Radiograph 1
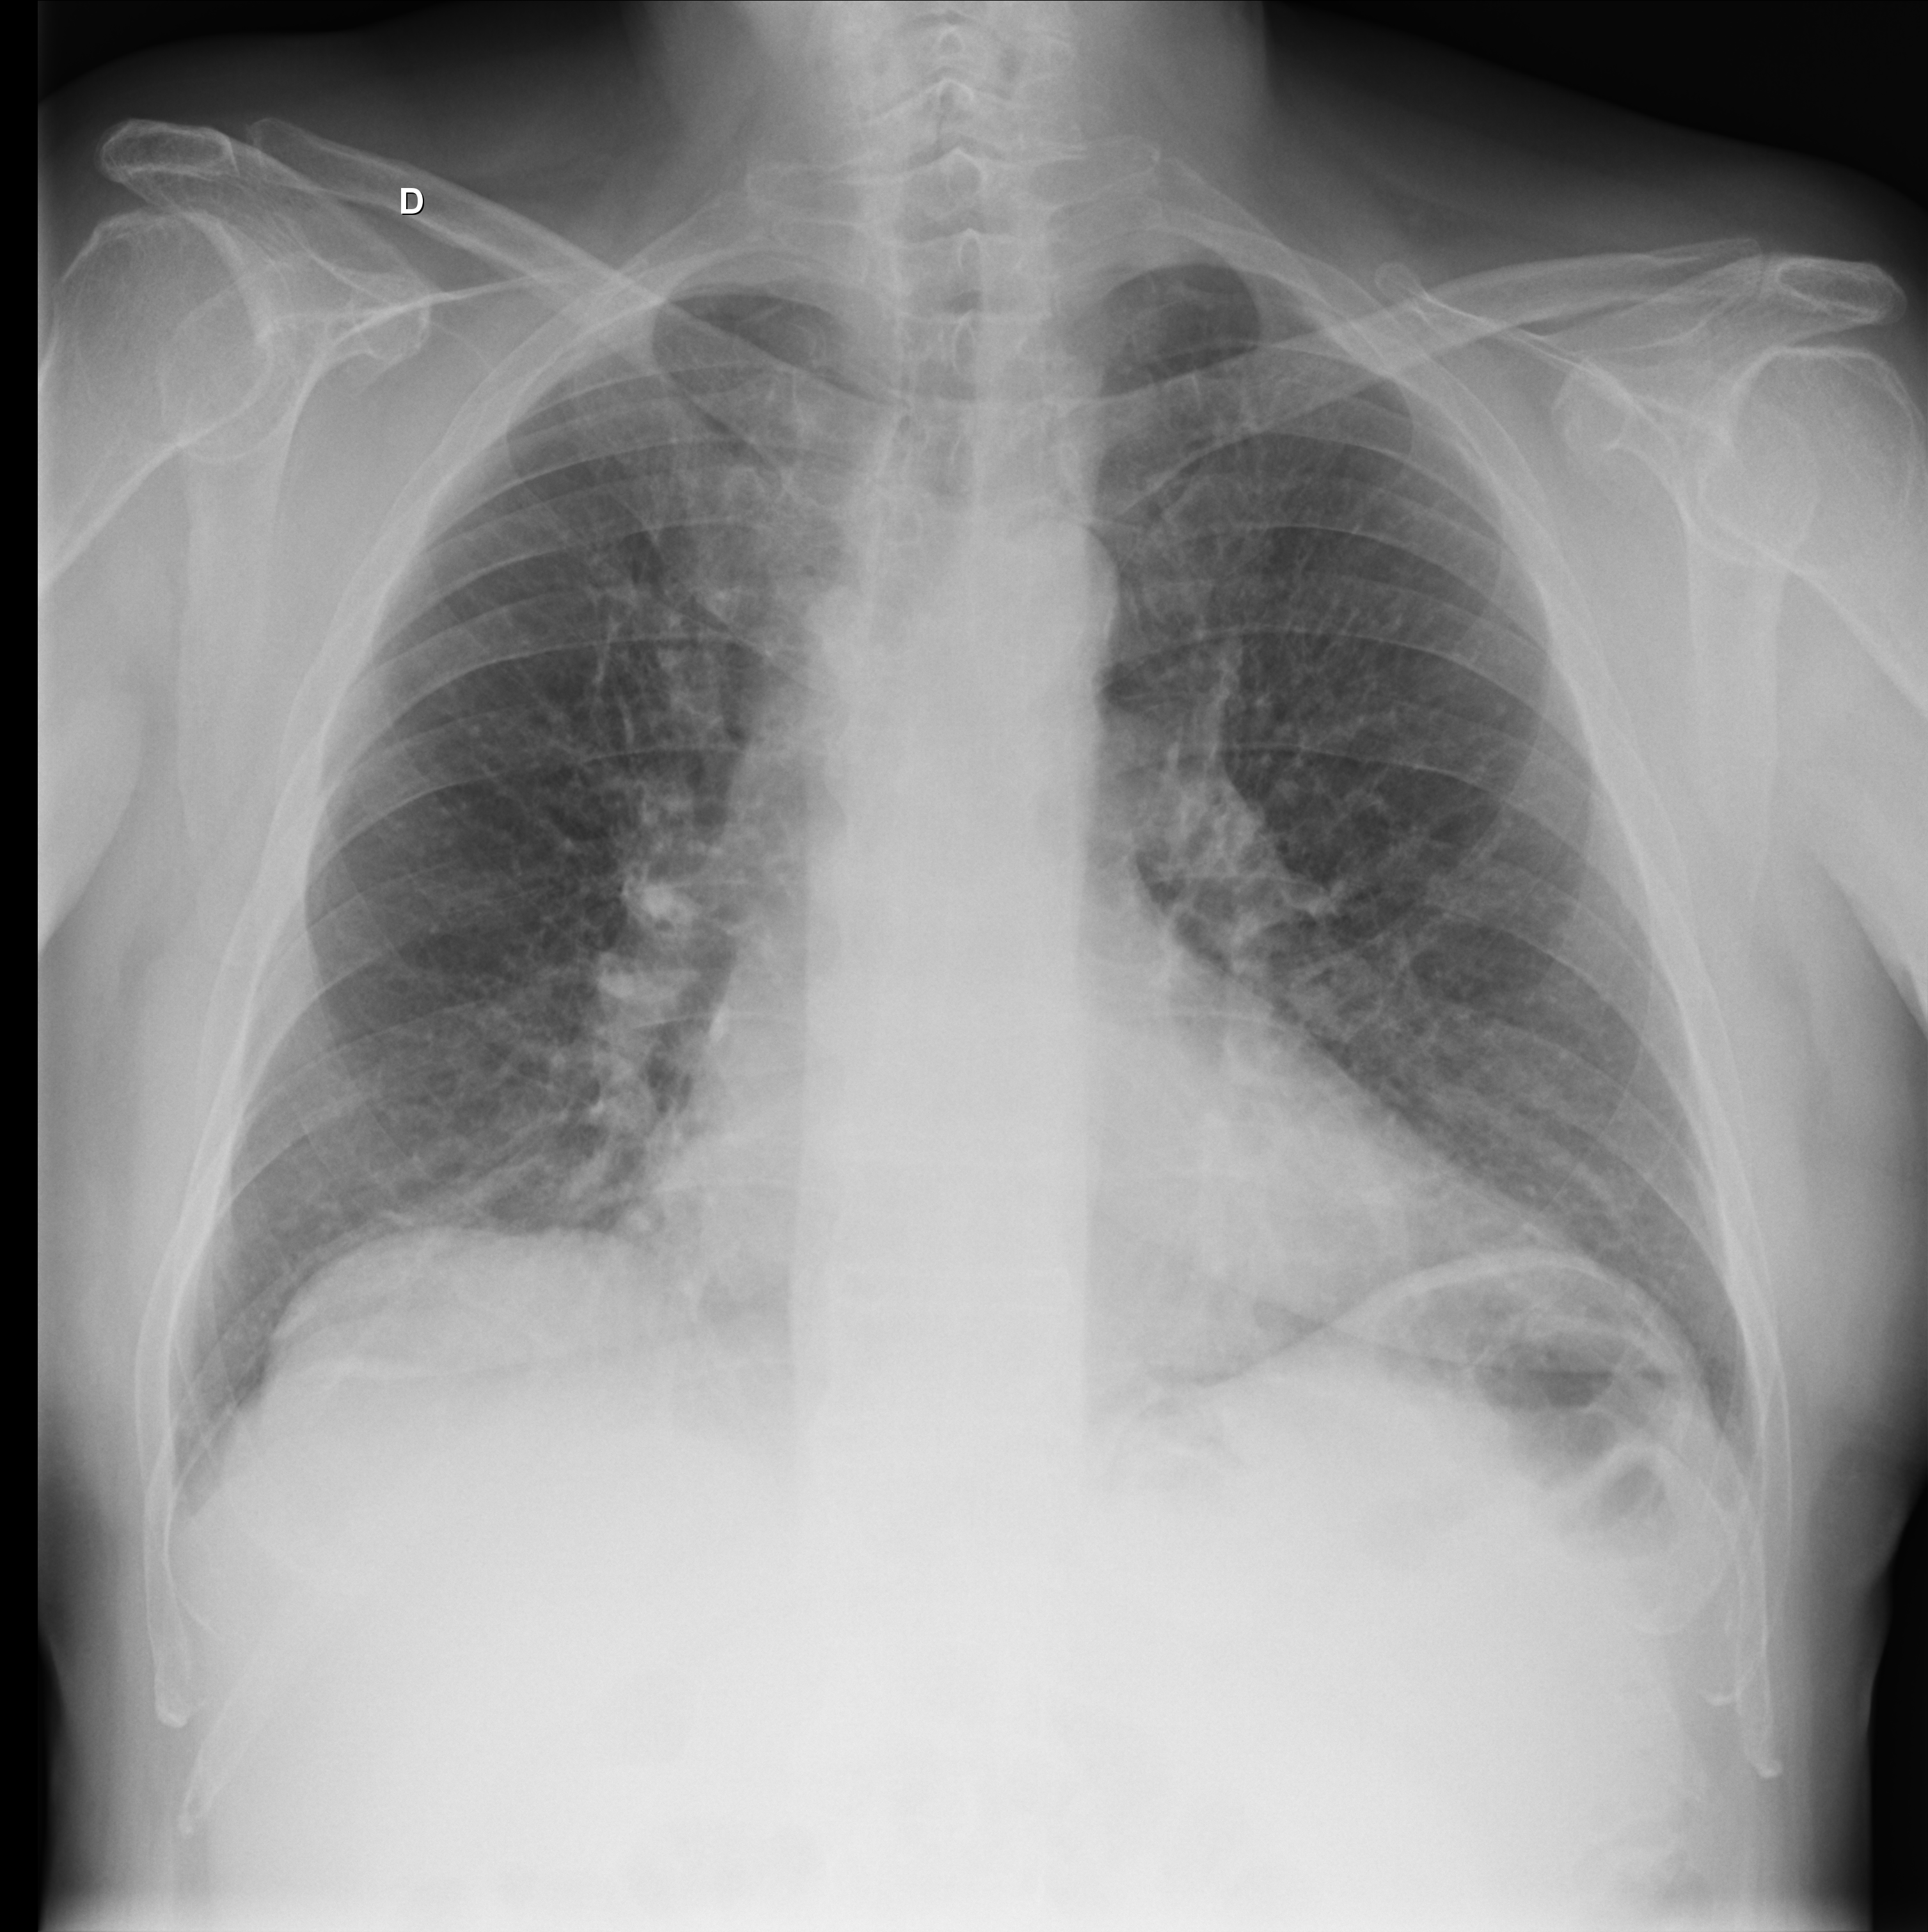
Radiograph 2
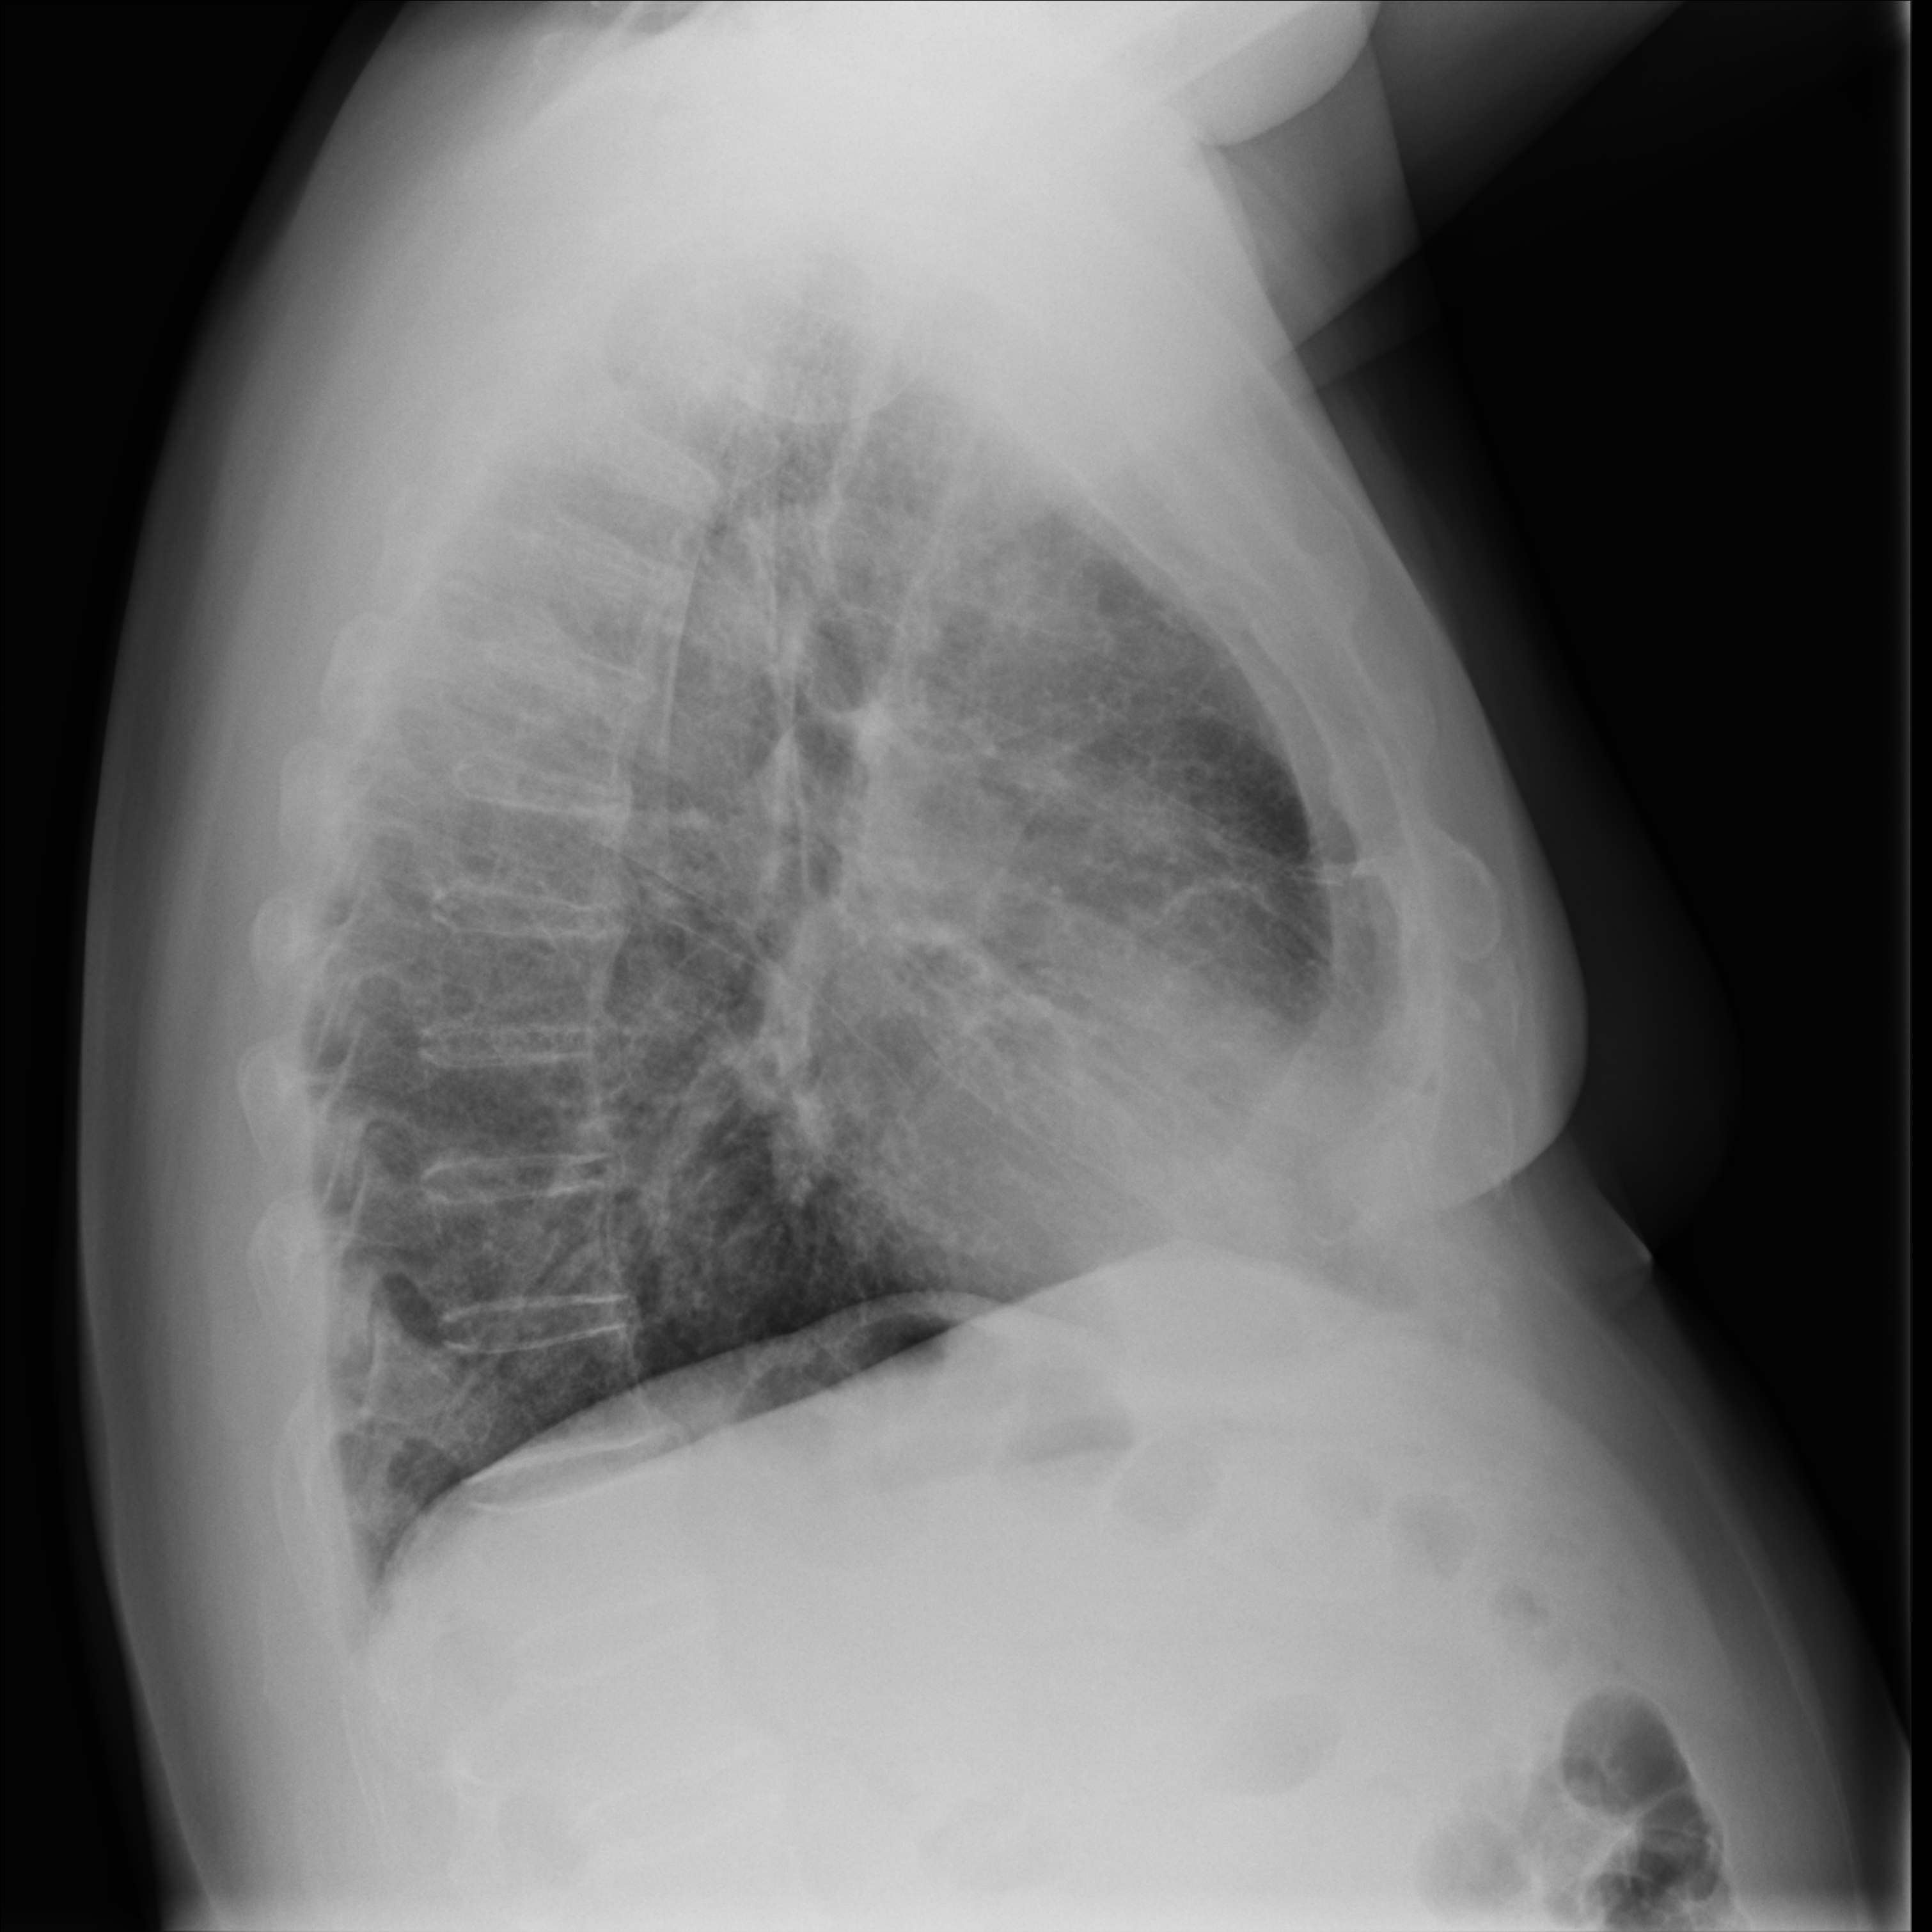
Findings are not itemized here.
Examination: chest radiography. Views: PA (Radiograph 1), lateral (Radiograph 2).
LABORATORY (SARS-CoV-2, nasopharyngeal swab):
Negative.
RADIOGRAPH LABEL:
No apparent lung abnormality.